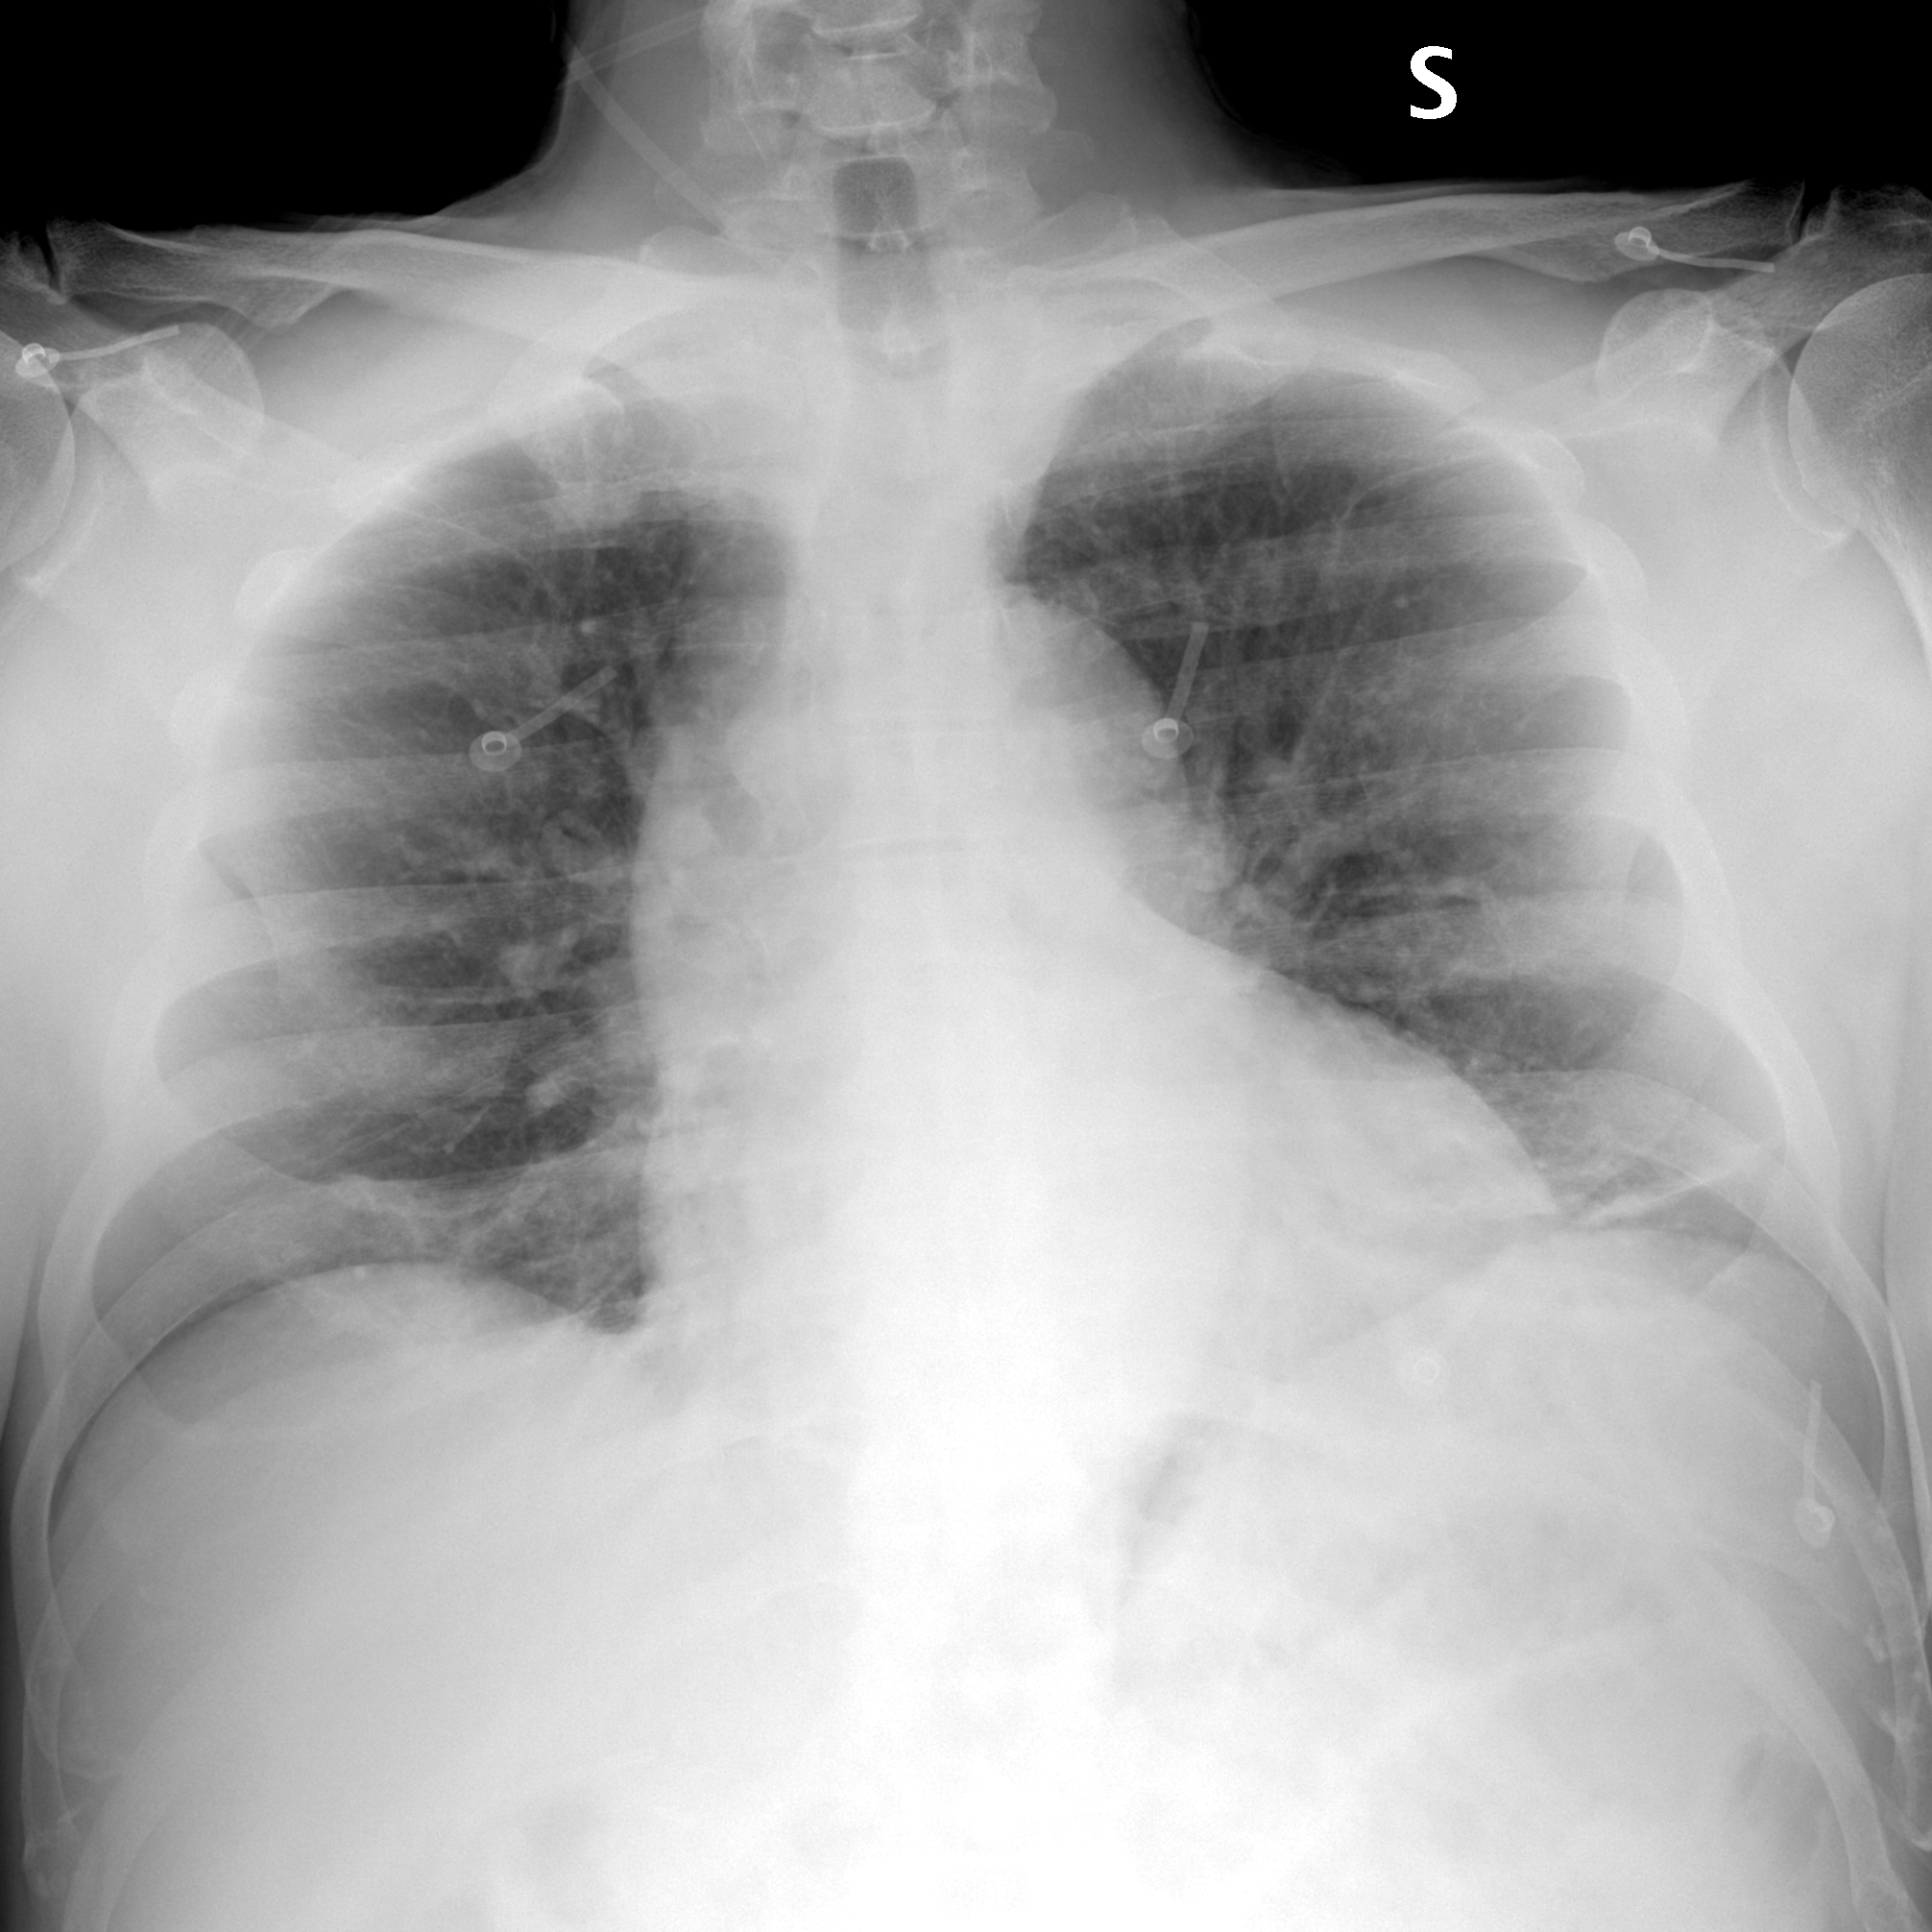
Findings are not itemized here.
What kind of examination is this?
This is a chest radiograph in the AP (anteroposterior) projection.
Laboratory testing of a nasopharyngeal swab was positive for SARS-CoV-2.